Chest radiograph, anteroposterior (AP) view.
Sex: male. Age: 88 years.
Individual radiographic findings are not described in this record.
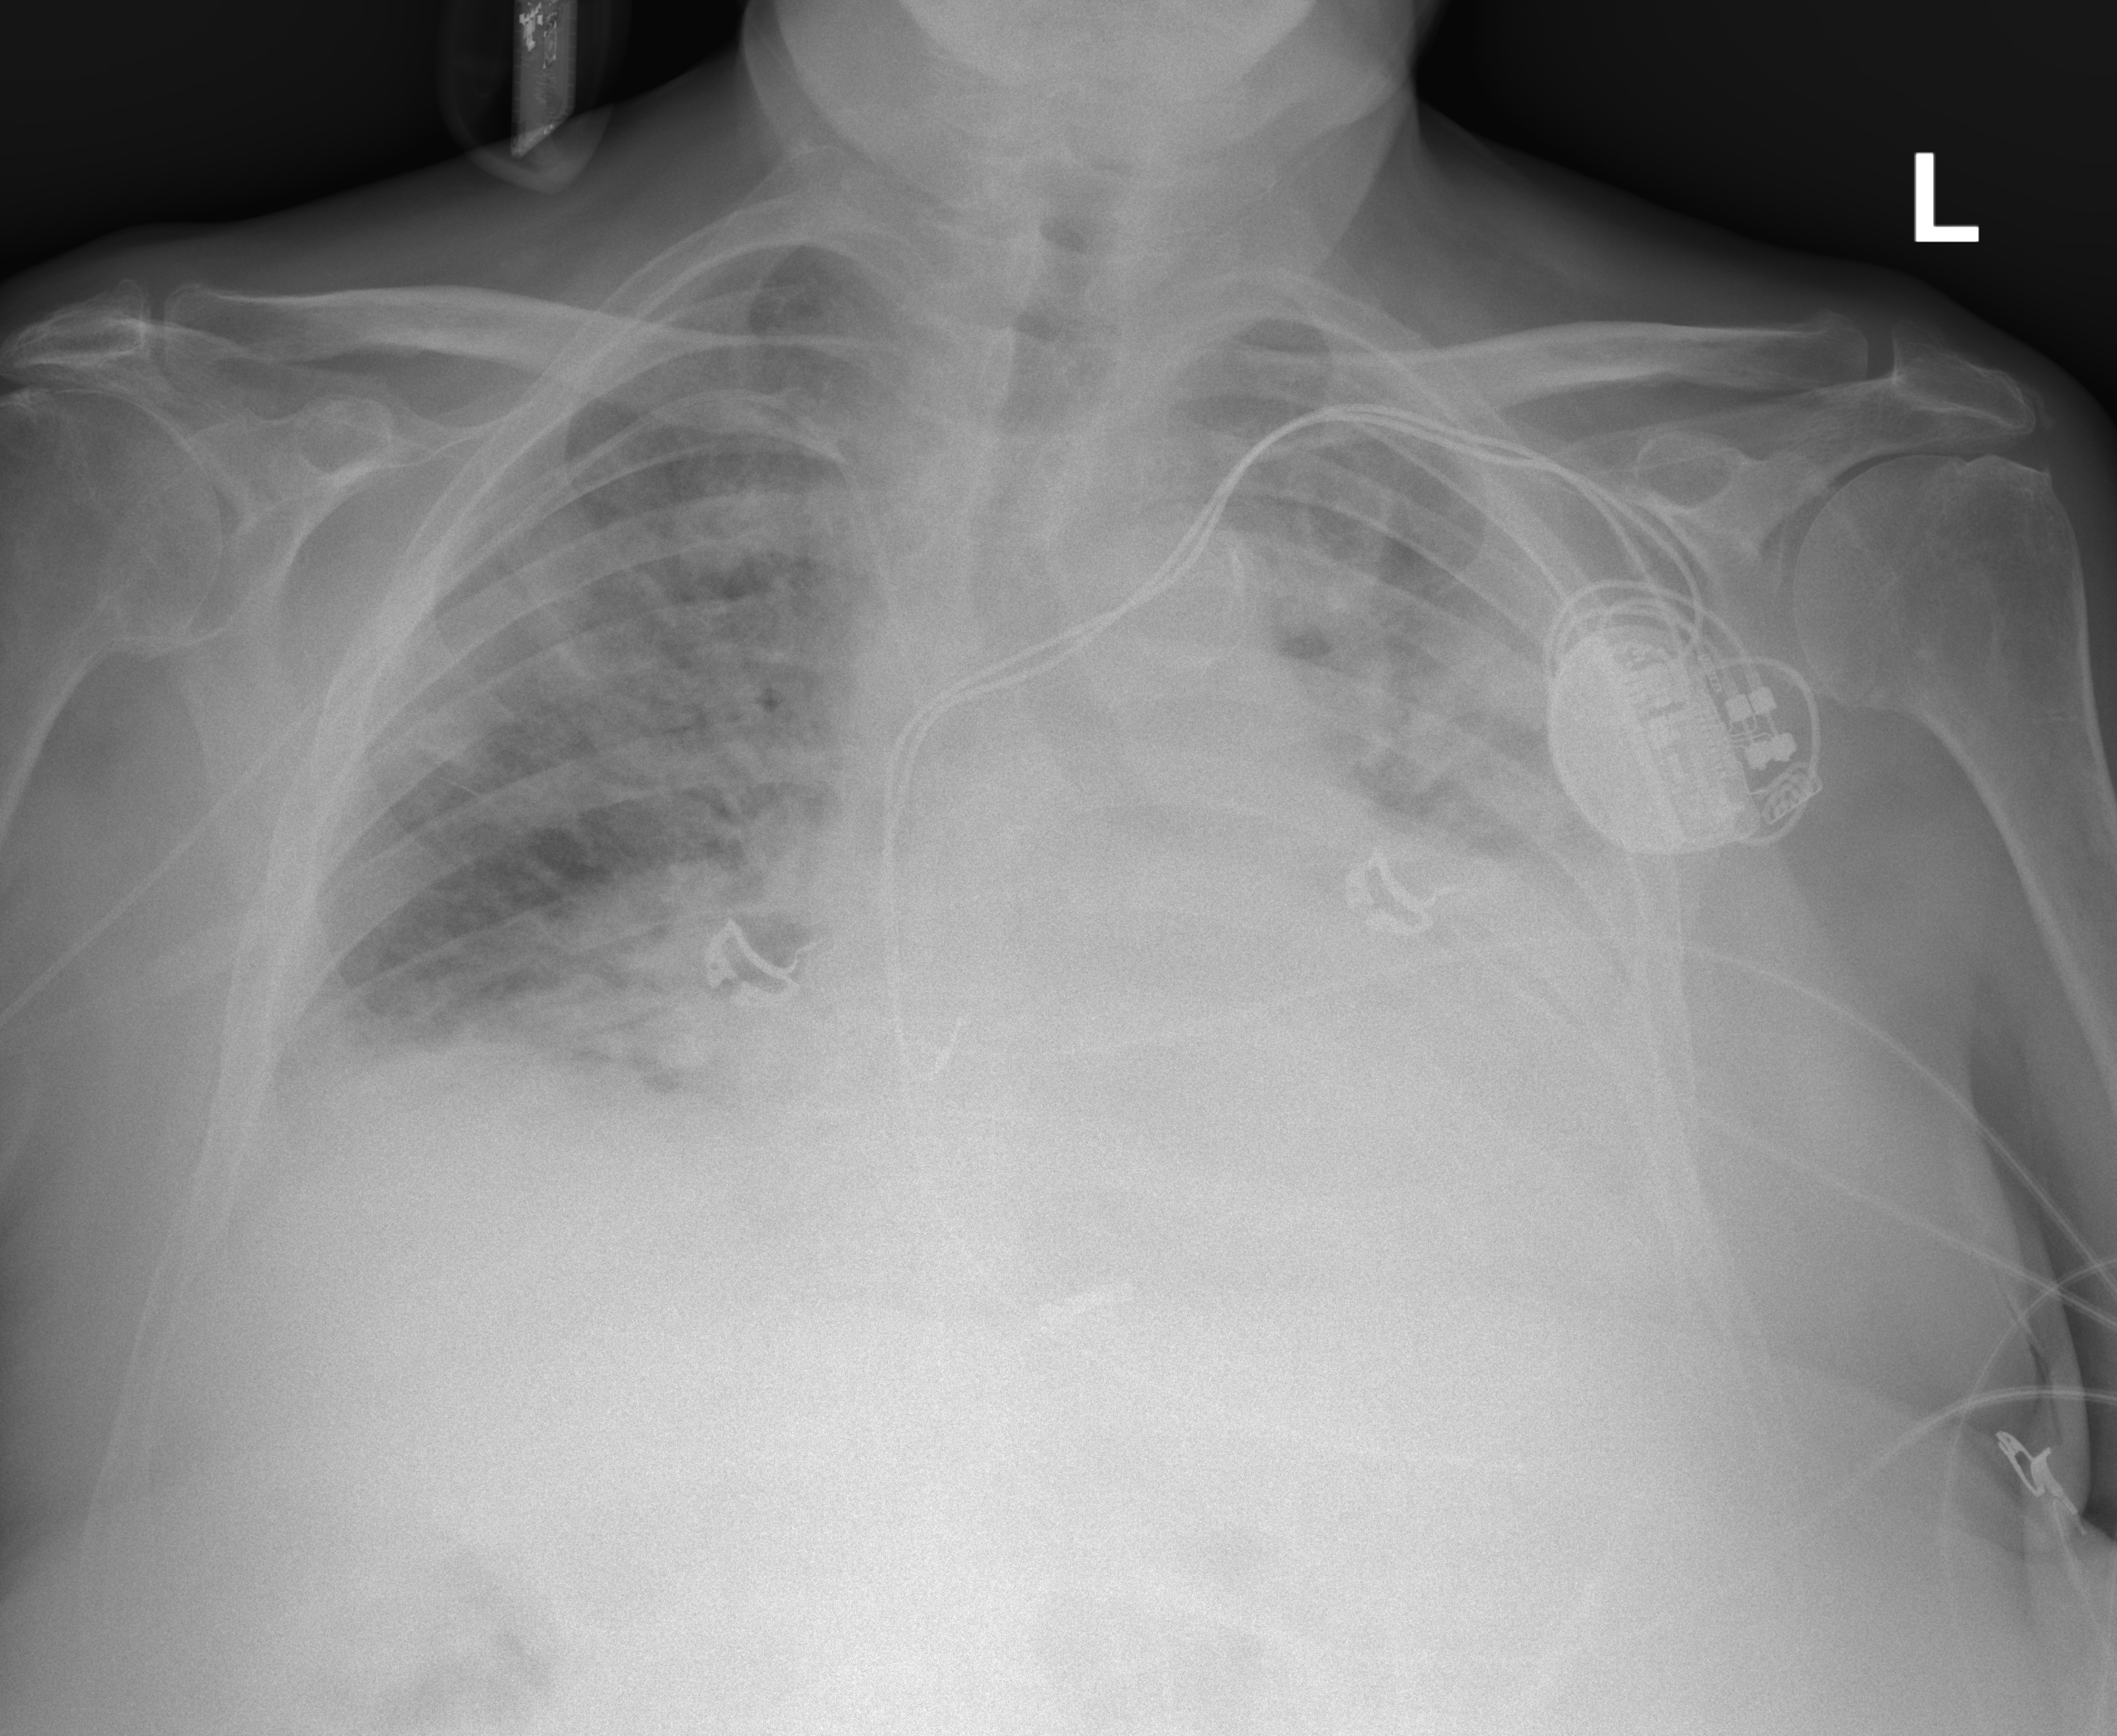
Laboratory testing of a nasopharyngeal swab was positive for SARS-CoV-2.
An abnormal finding was recorded.